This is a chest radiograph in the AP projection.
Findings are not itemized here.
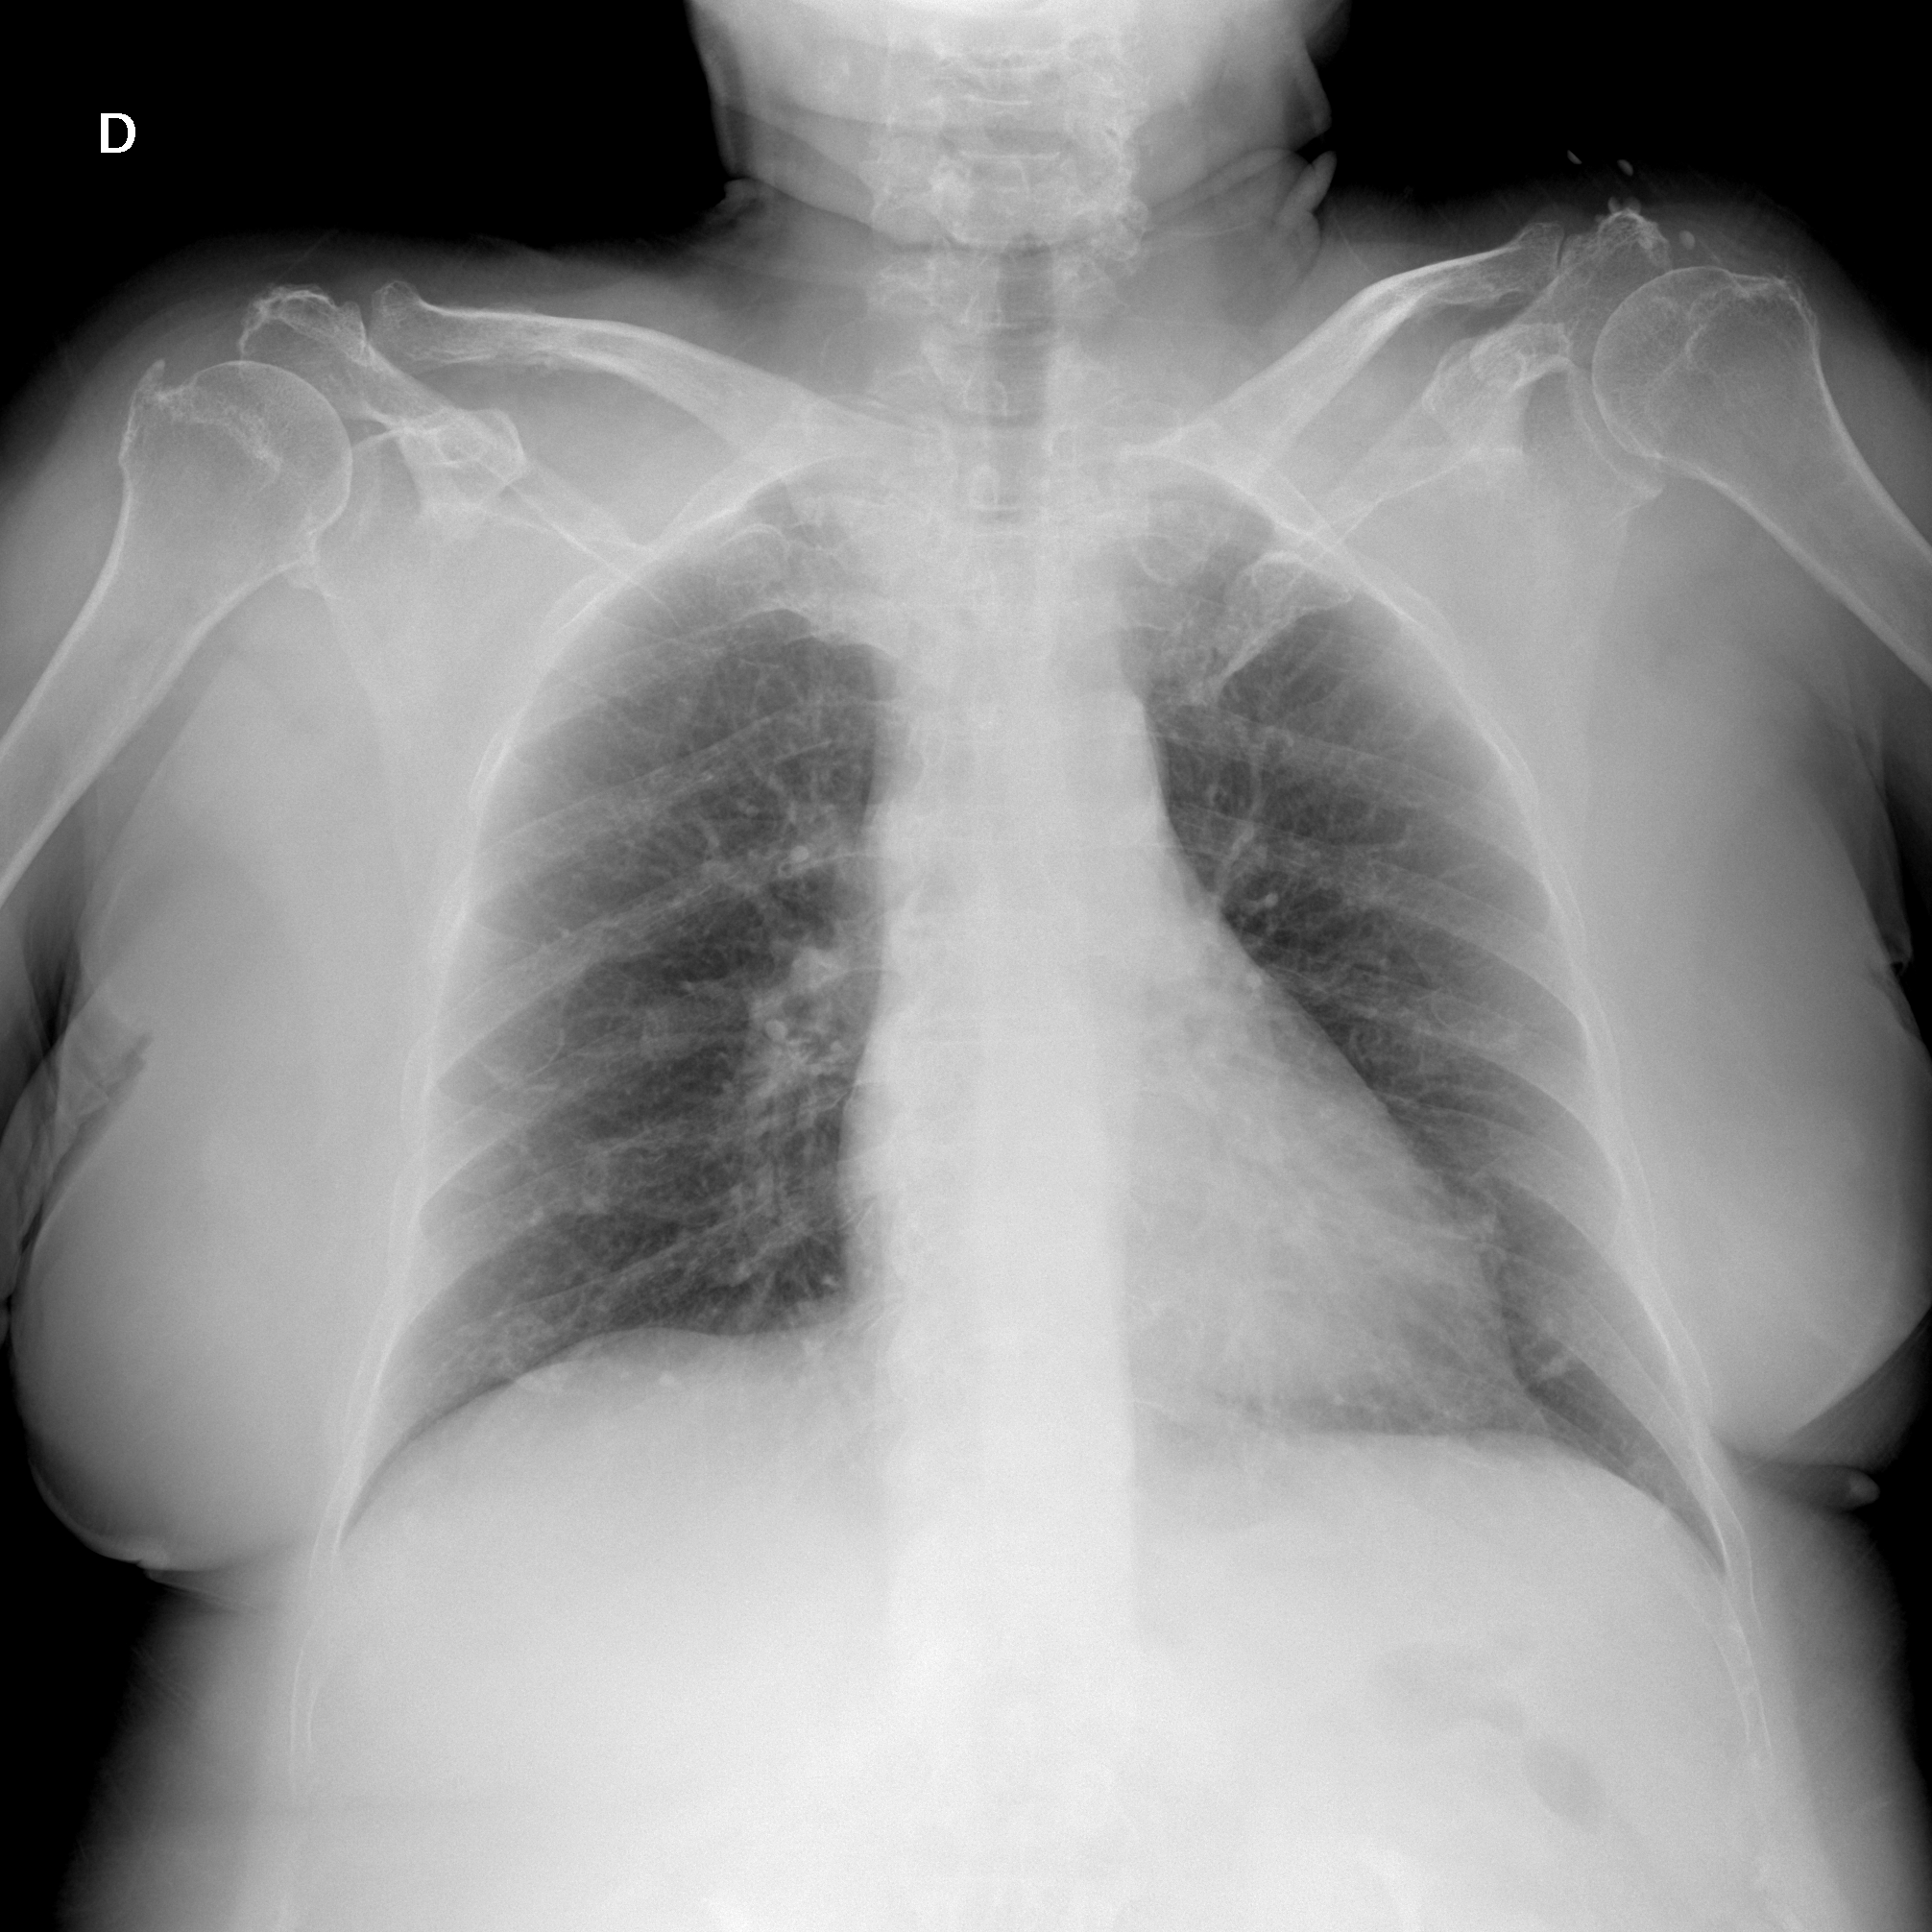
The nasopharyngeal swab was negative for SARS-CoV-2.
No apparent lung pathology was recorded.